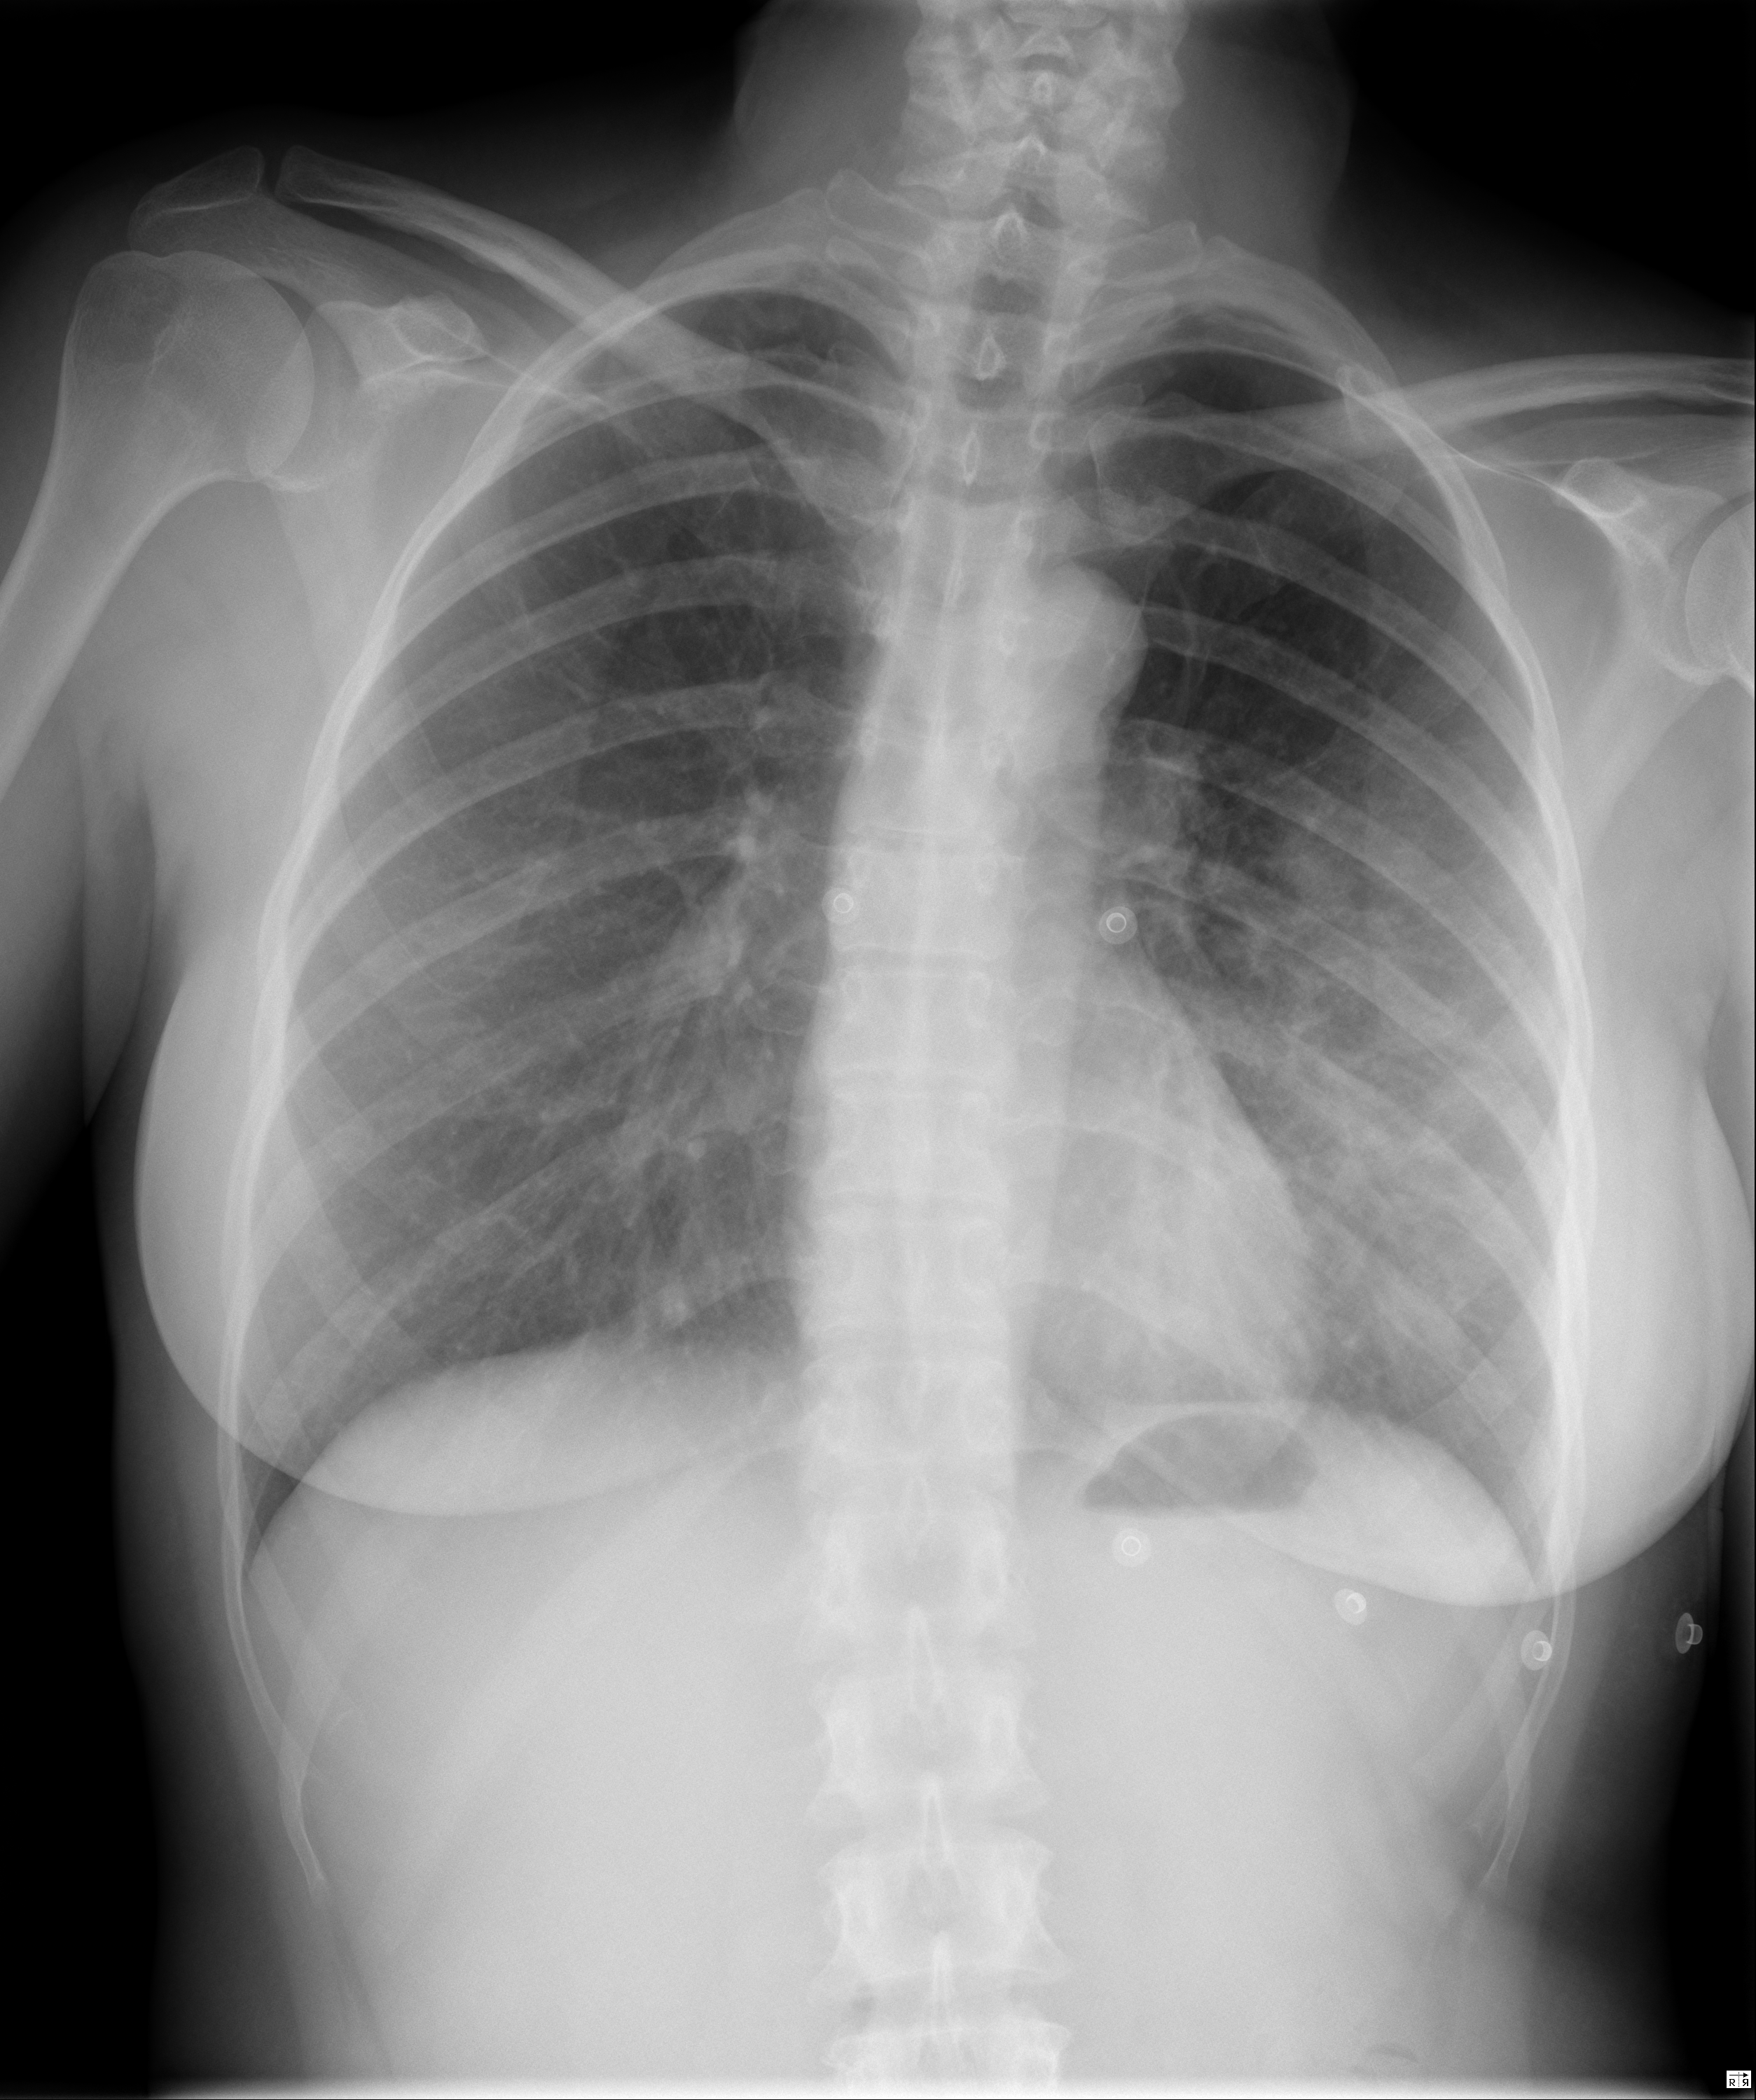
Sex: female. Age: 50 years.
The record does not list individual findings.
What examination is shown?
CXR, posteroanterior (PA).
The nasopharyngeal swab was positive for SARS-CoV-2.